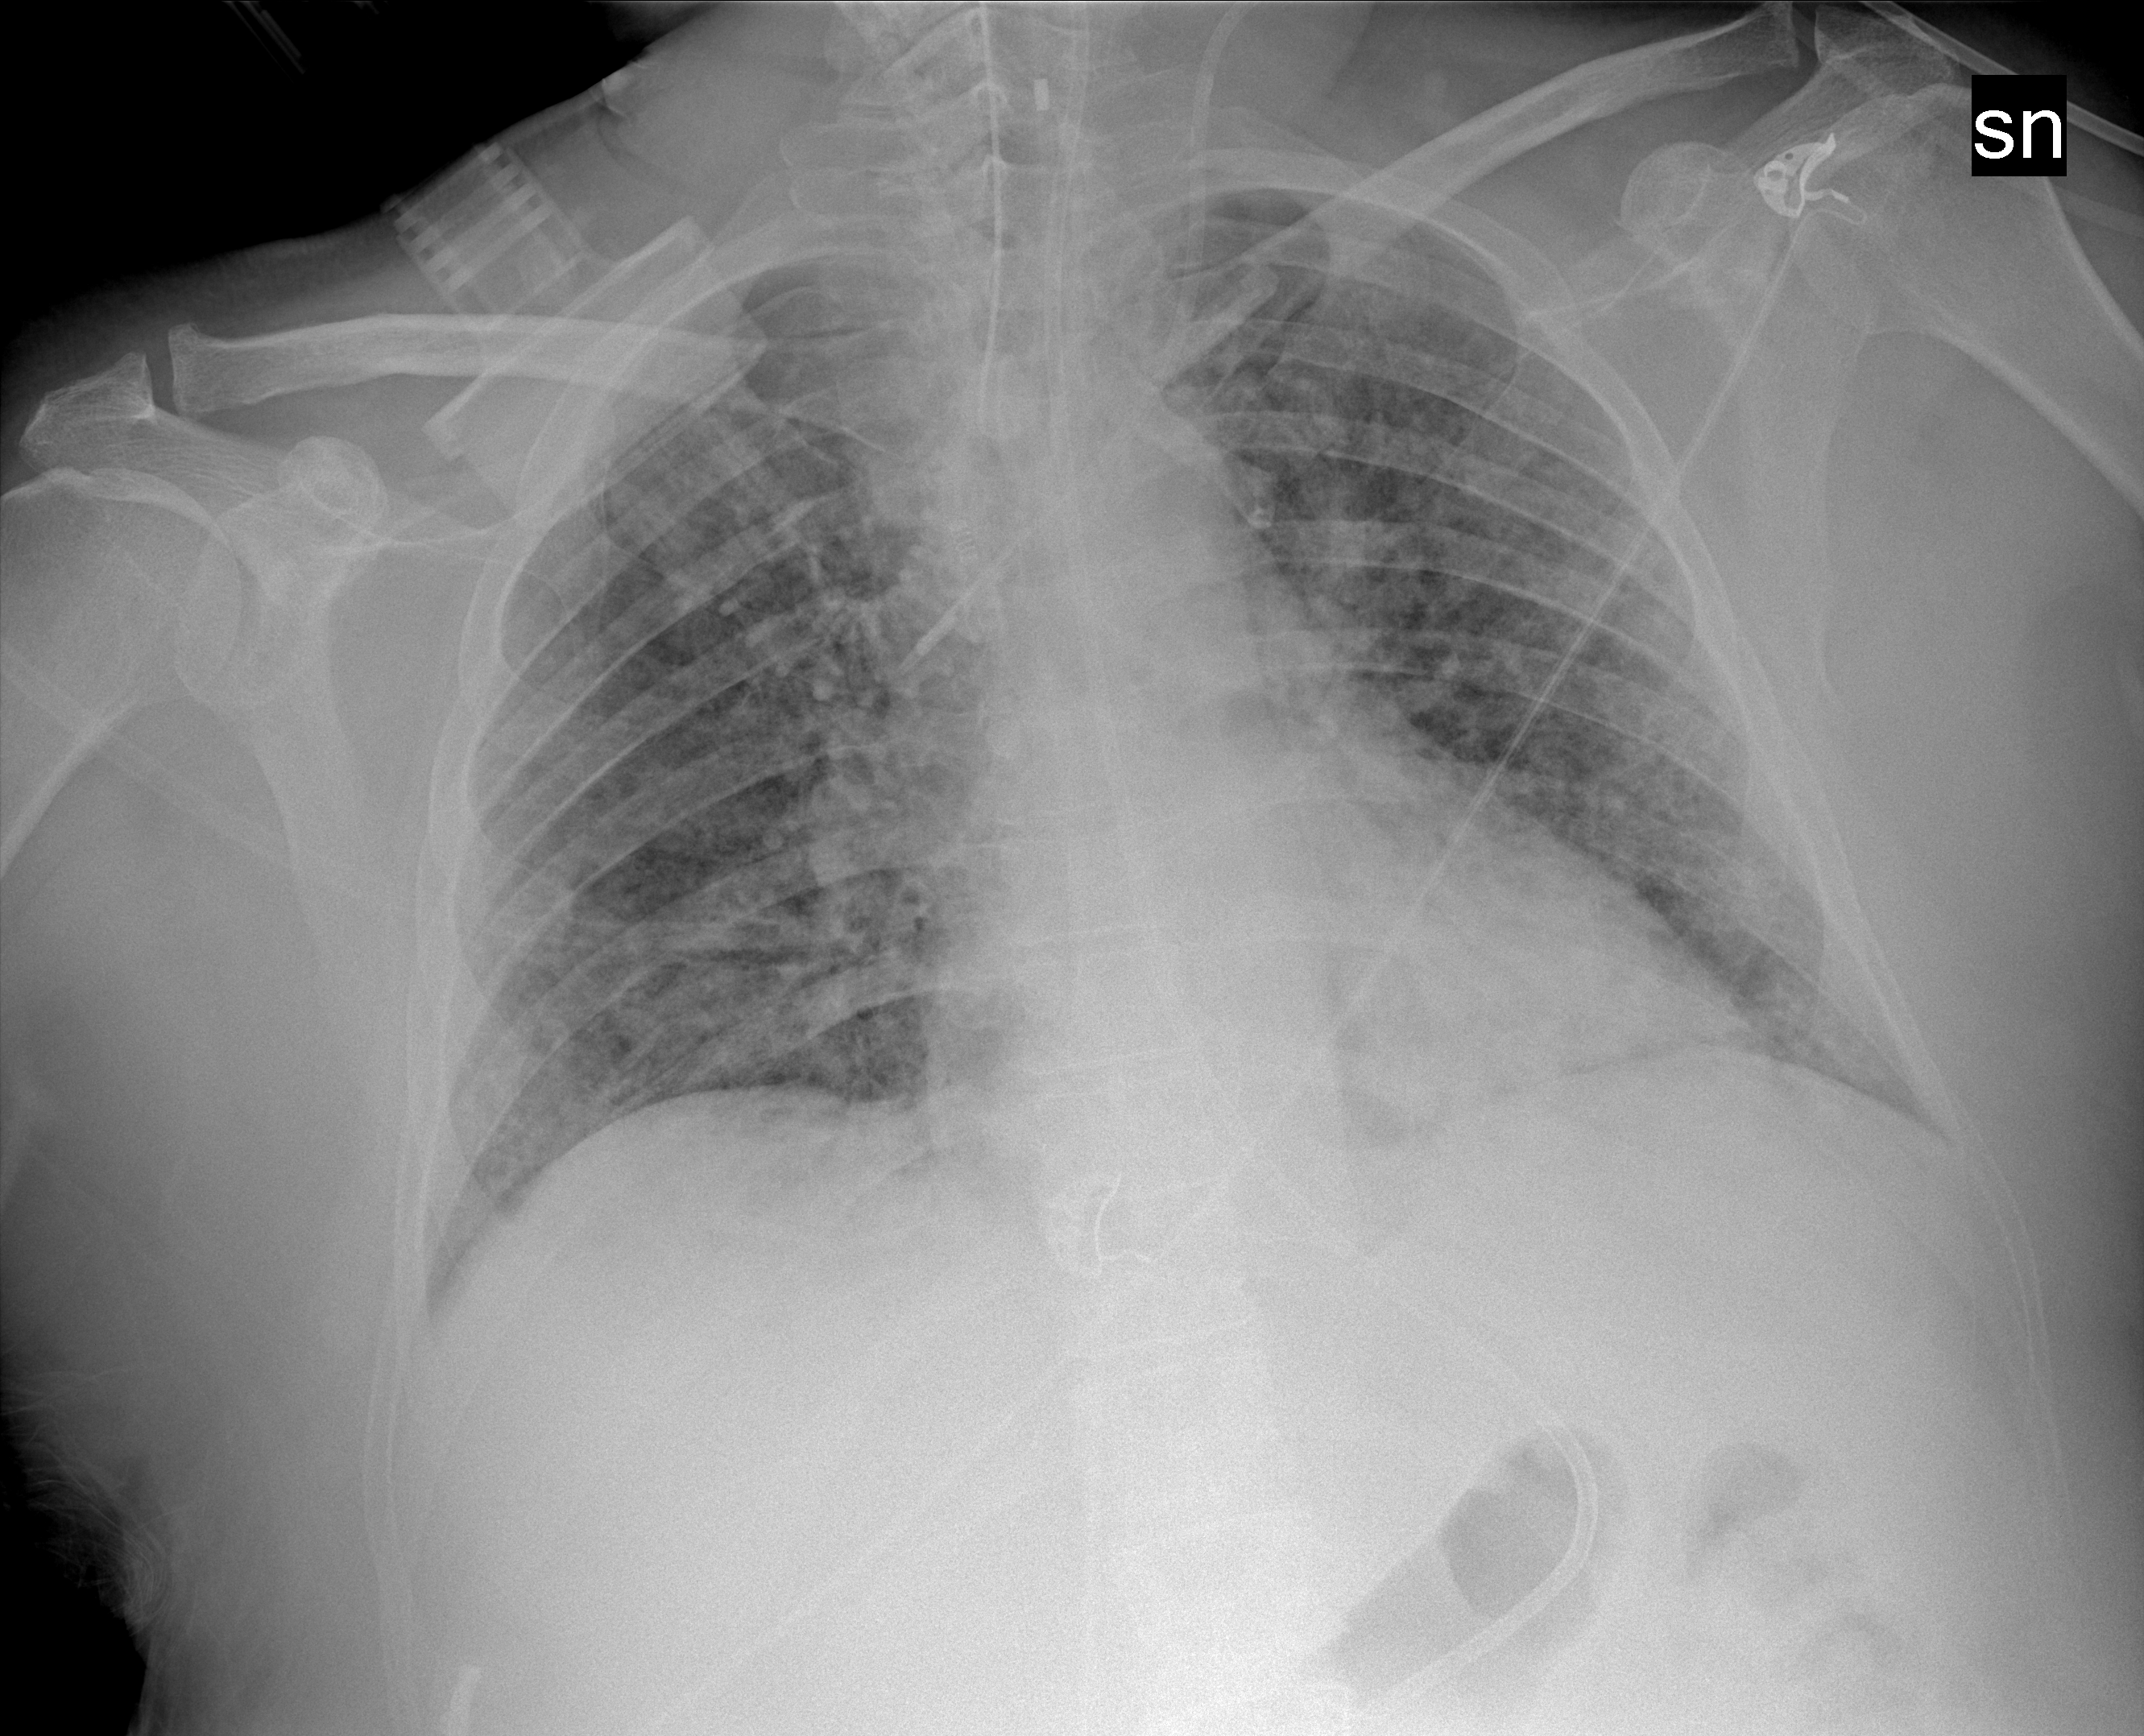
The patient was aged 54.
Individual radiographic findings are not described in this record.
Study: chest X-ray
View: anteroposterior (AP)
Patient sex: male
SARS-CoV-2 swab result: positive
Radiologists' label: abnormal (finding recorded)